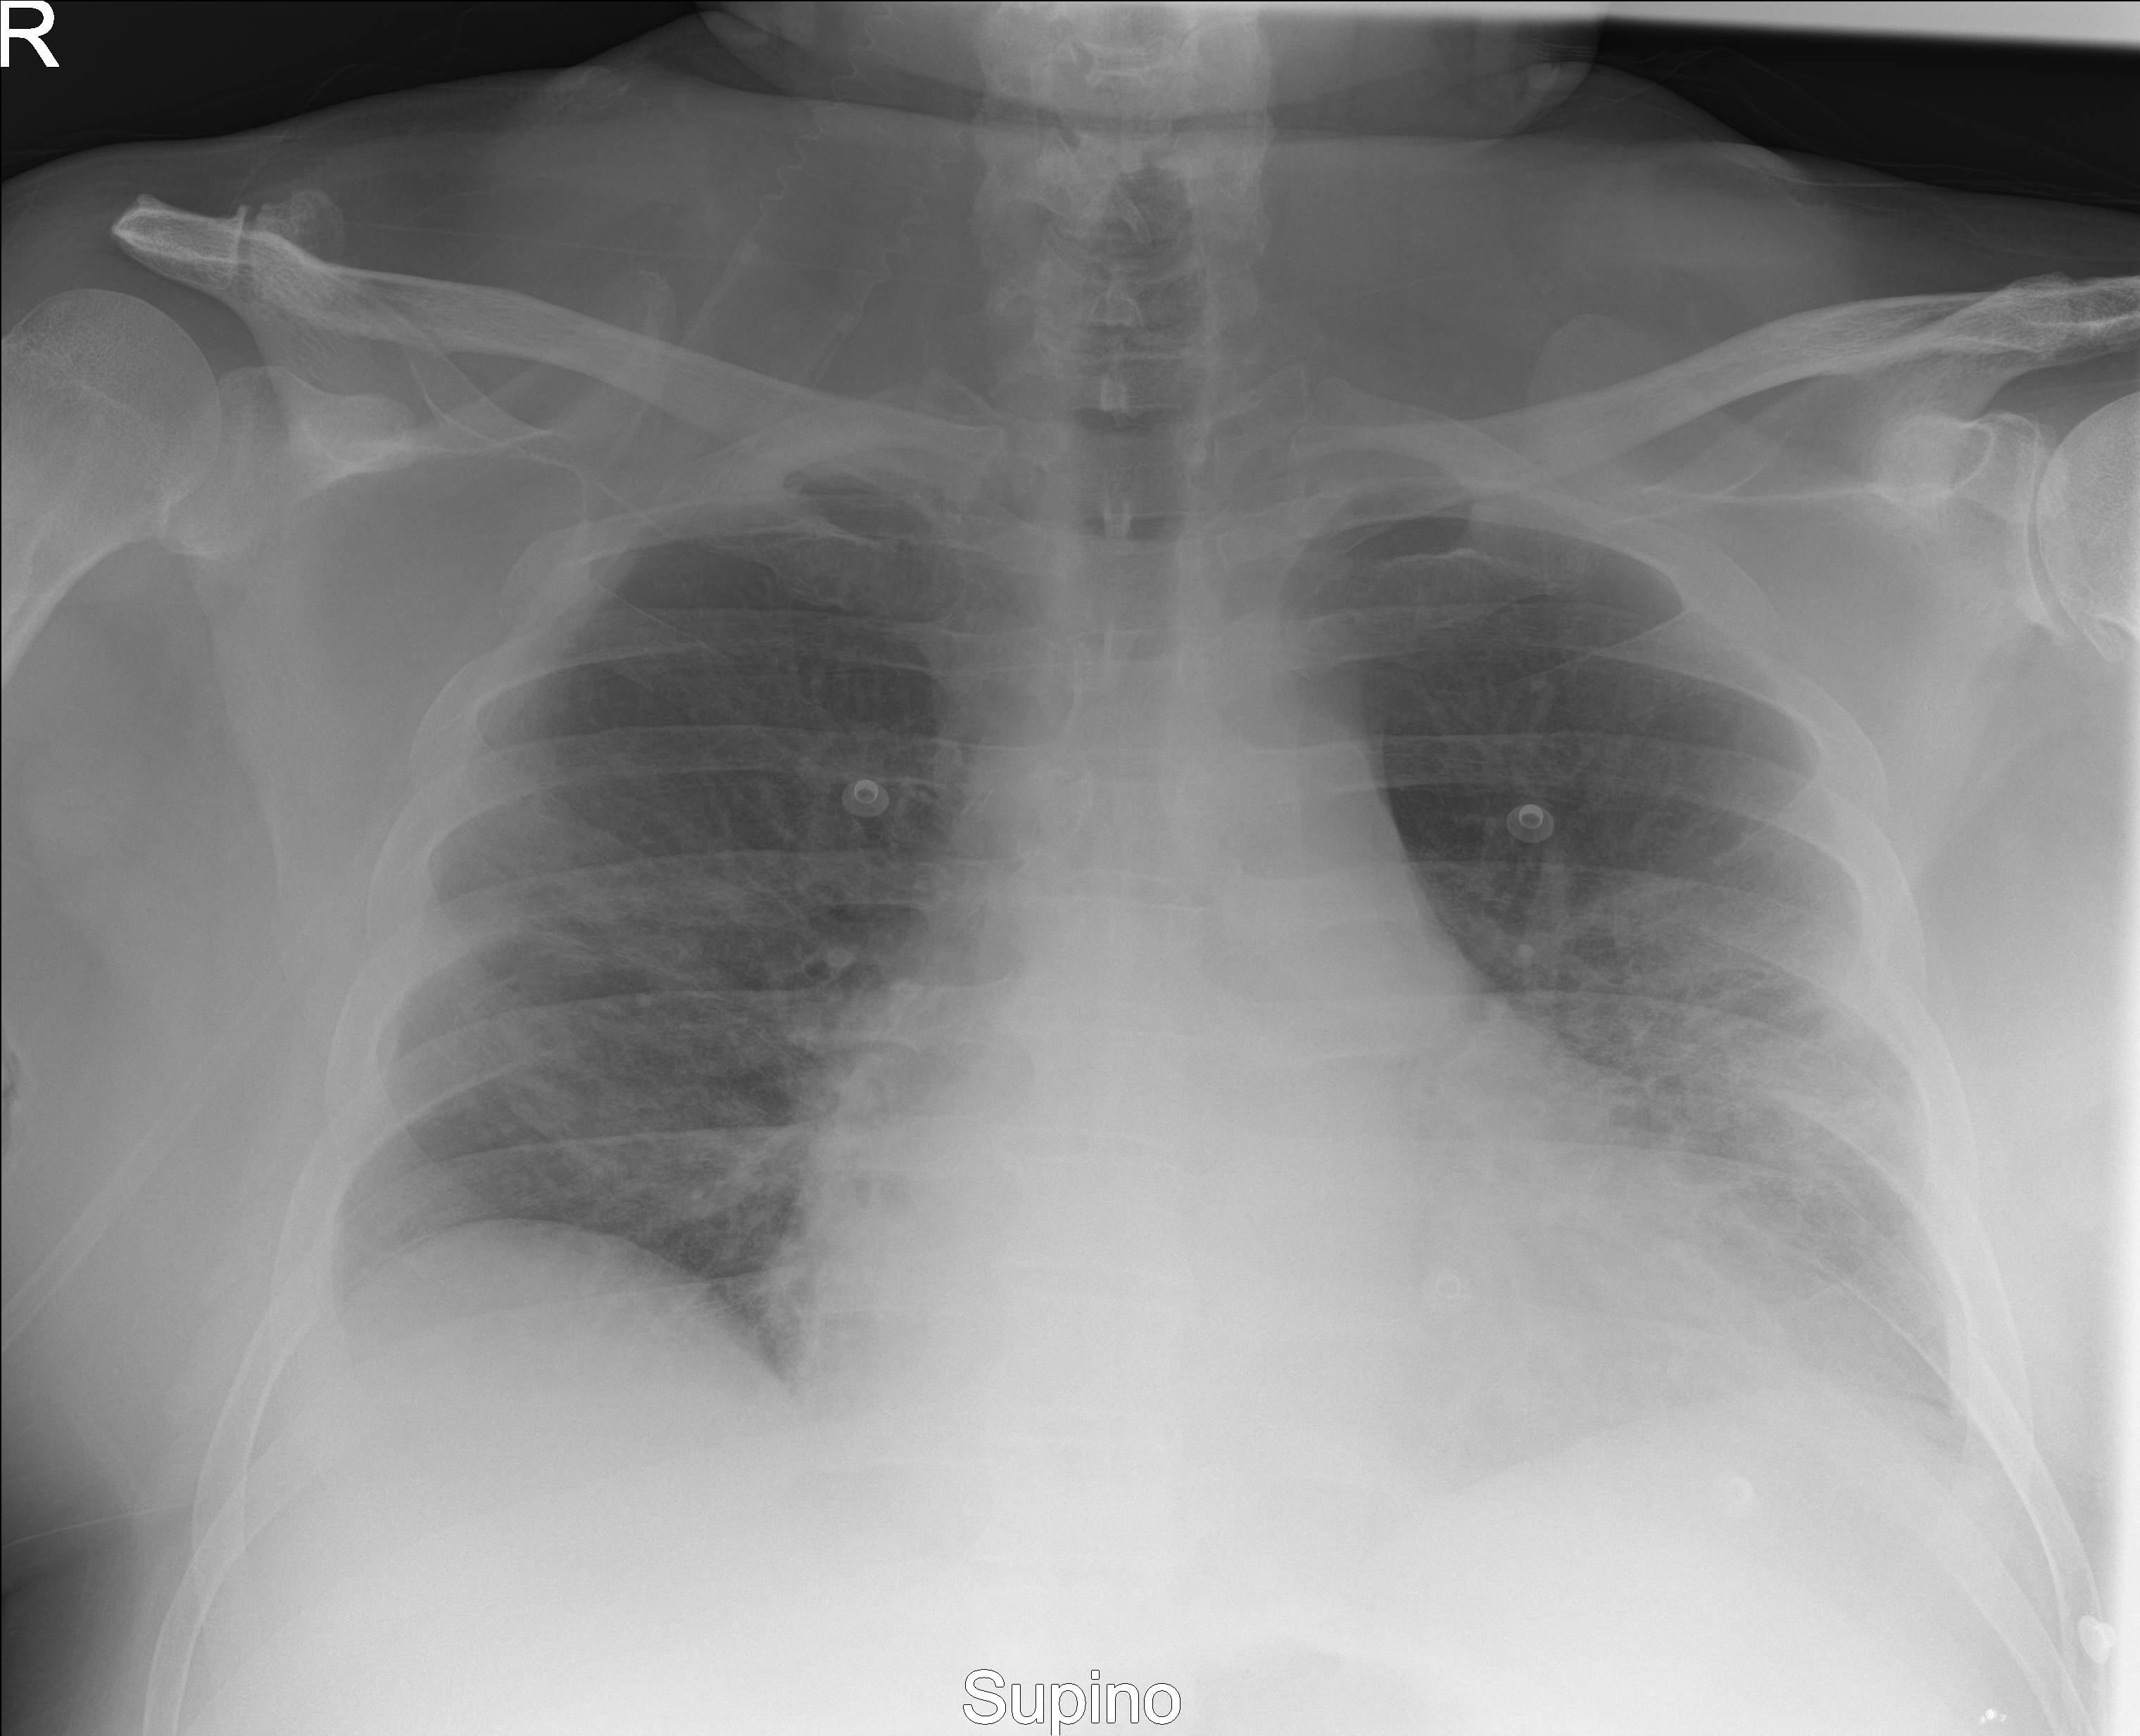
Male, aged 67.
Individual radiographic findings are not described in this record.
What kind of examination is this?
Chest X-ray, AP (anteroposterior) projection.
Laboratory testing of a nasopharyngeal swab was positive for SARS-CoV-2.